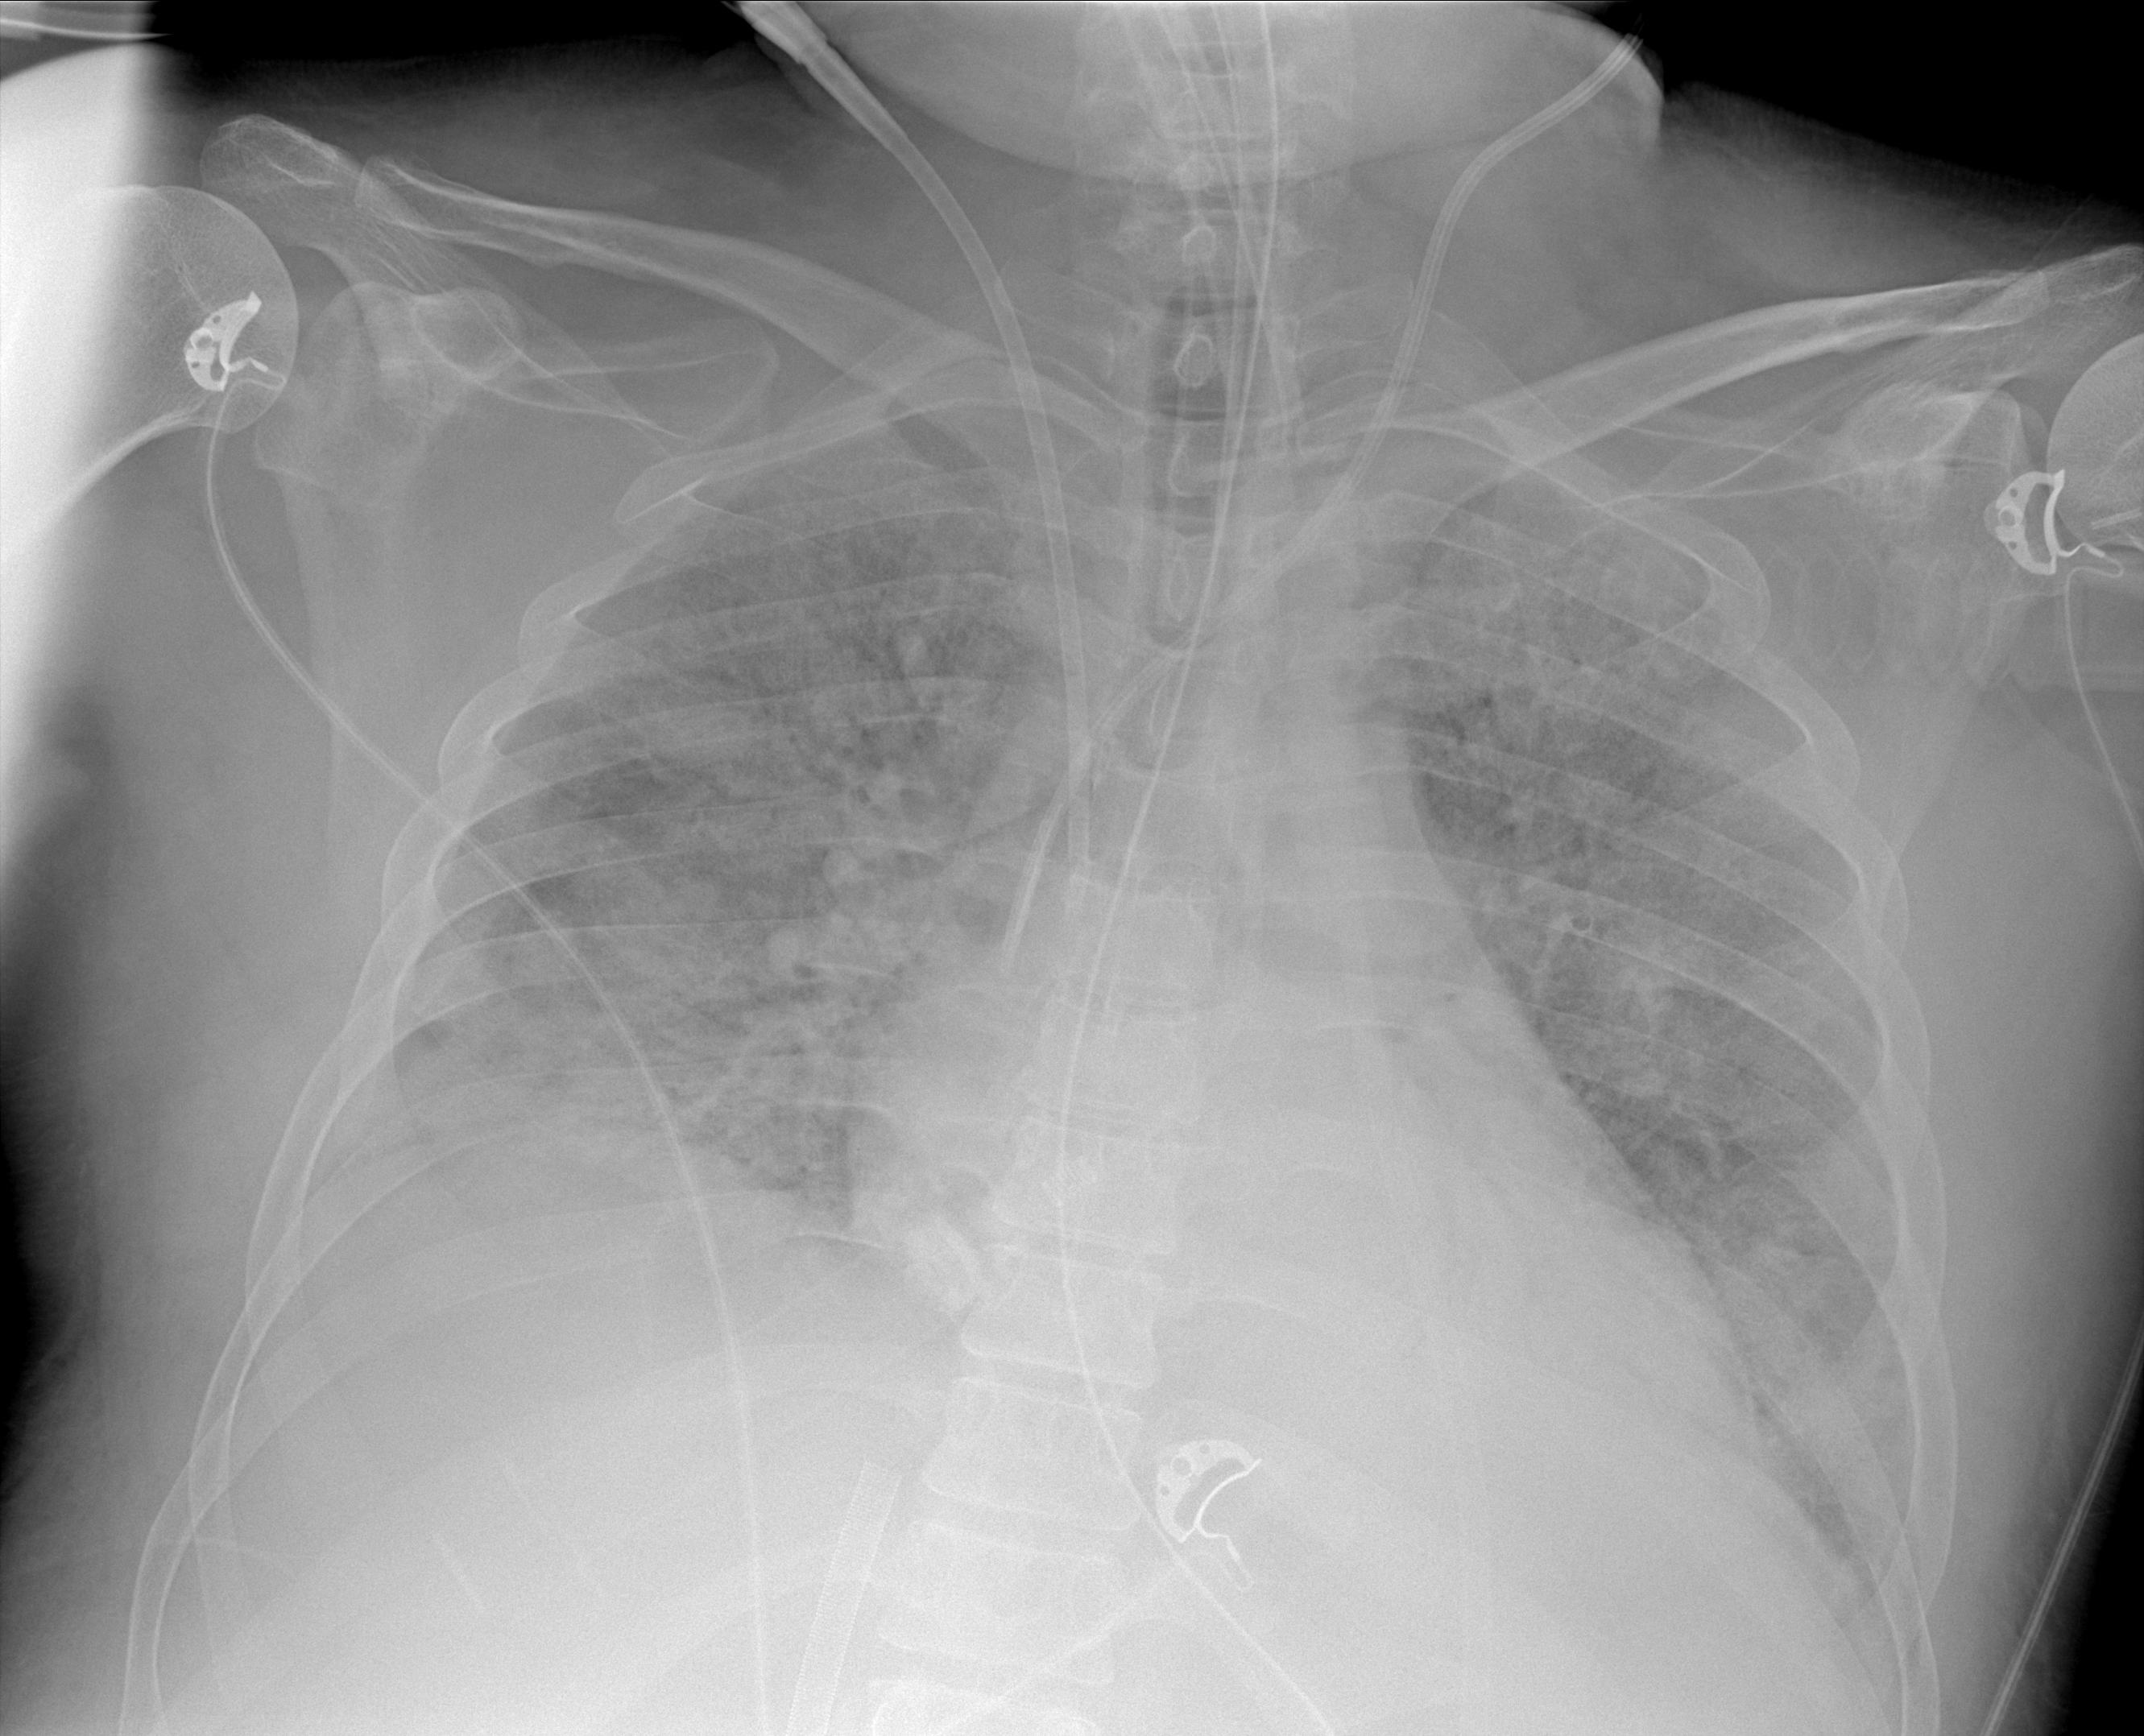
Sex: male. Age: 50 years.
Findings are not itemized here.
Chest radiograph, AP view.
The nasopharyngeal swab was positive for SARS-CoV-2.
Radiologists recorded an abnormal finding.